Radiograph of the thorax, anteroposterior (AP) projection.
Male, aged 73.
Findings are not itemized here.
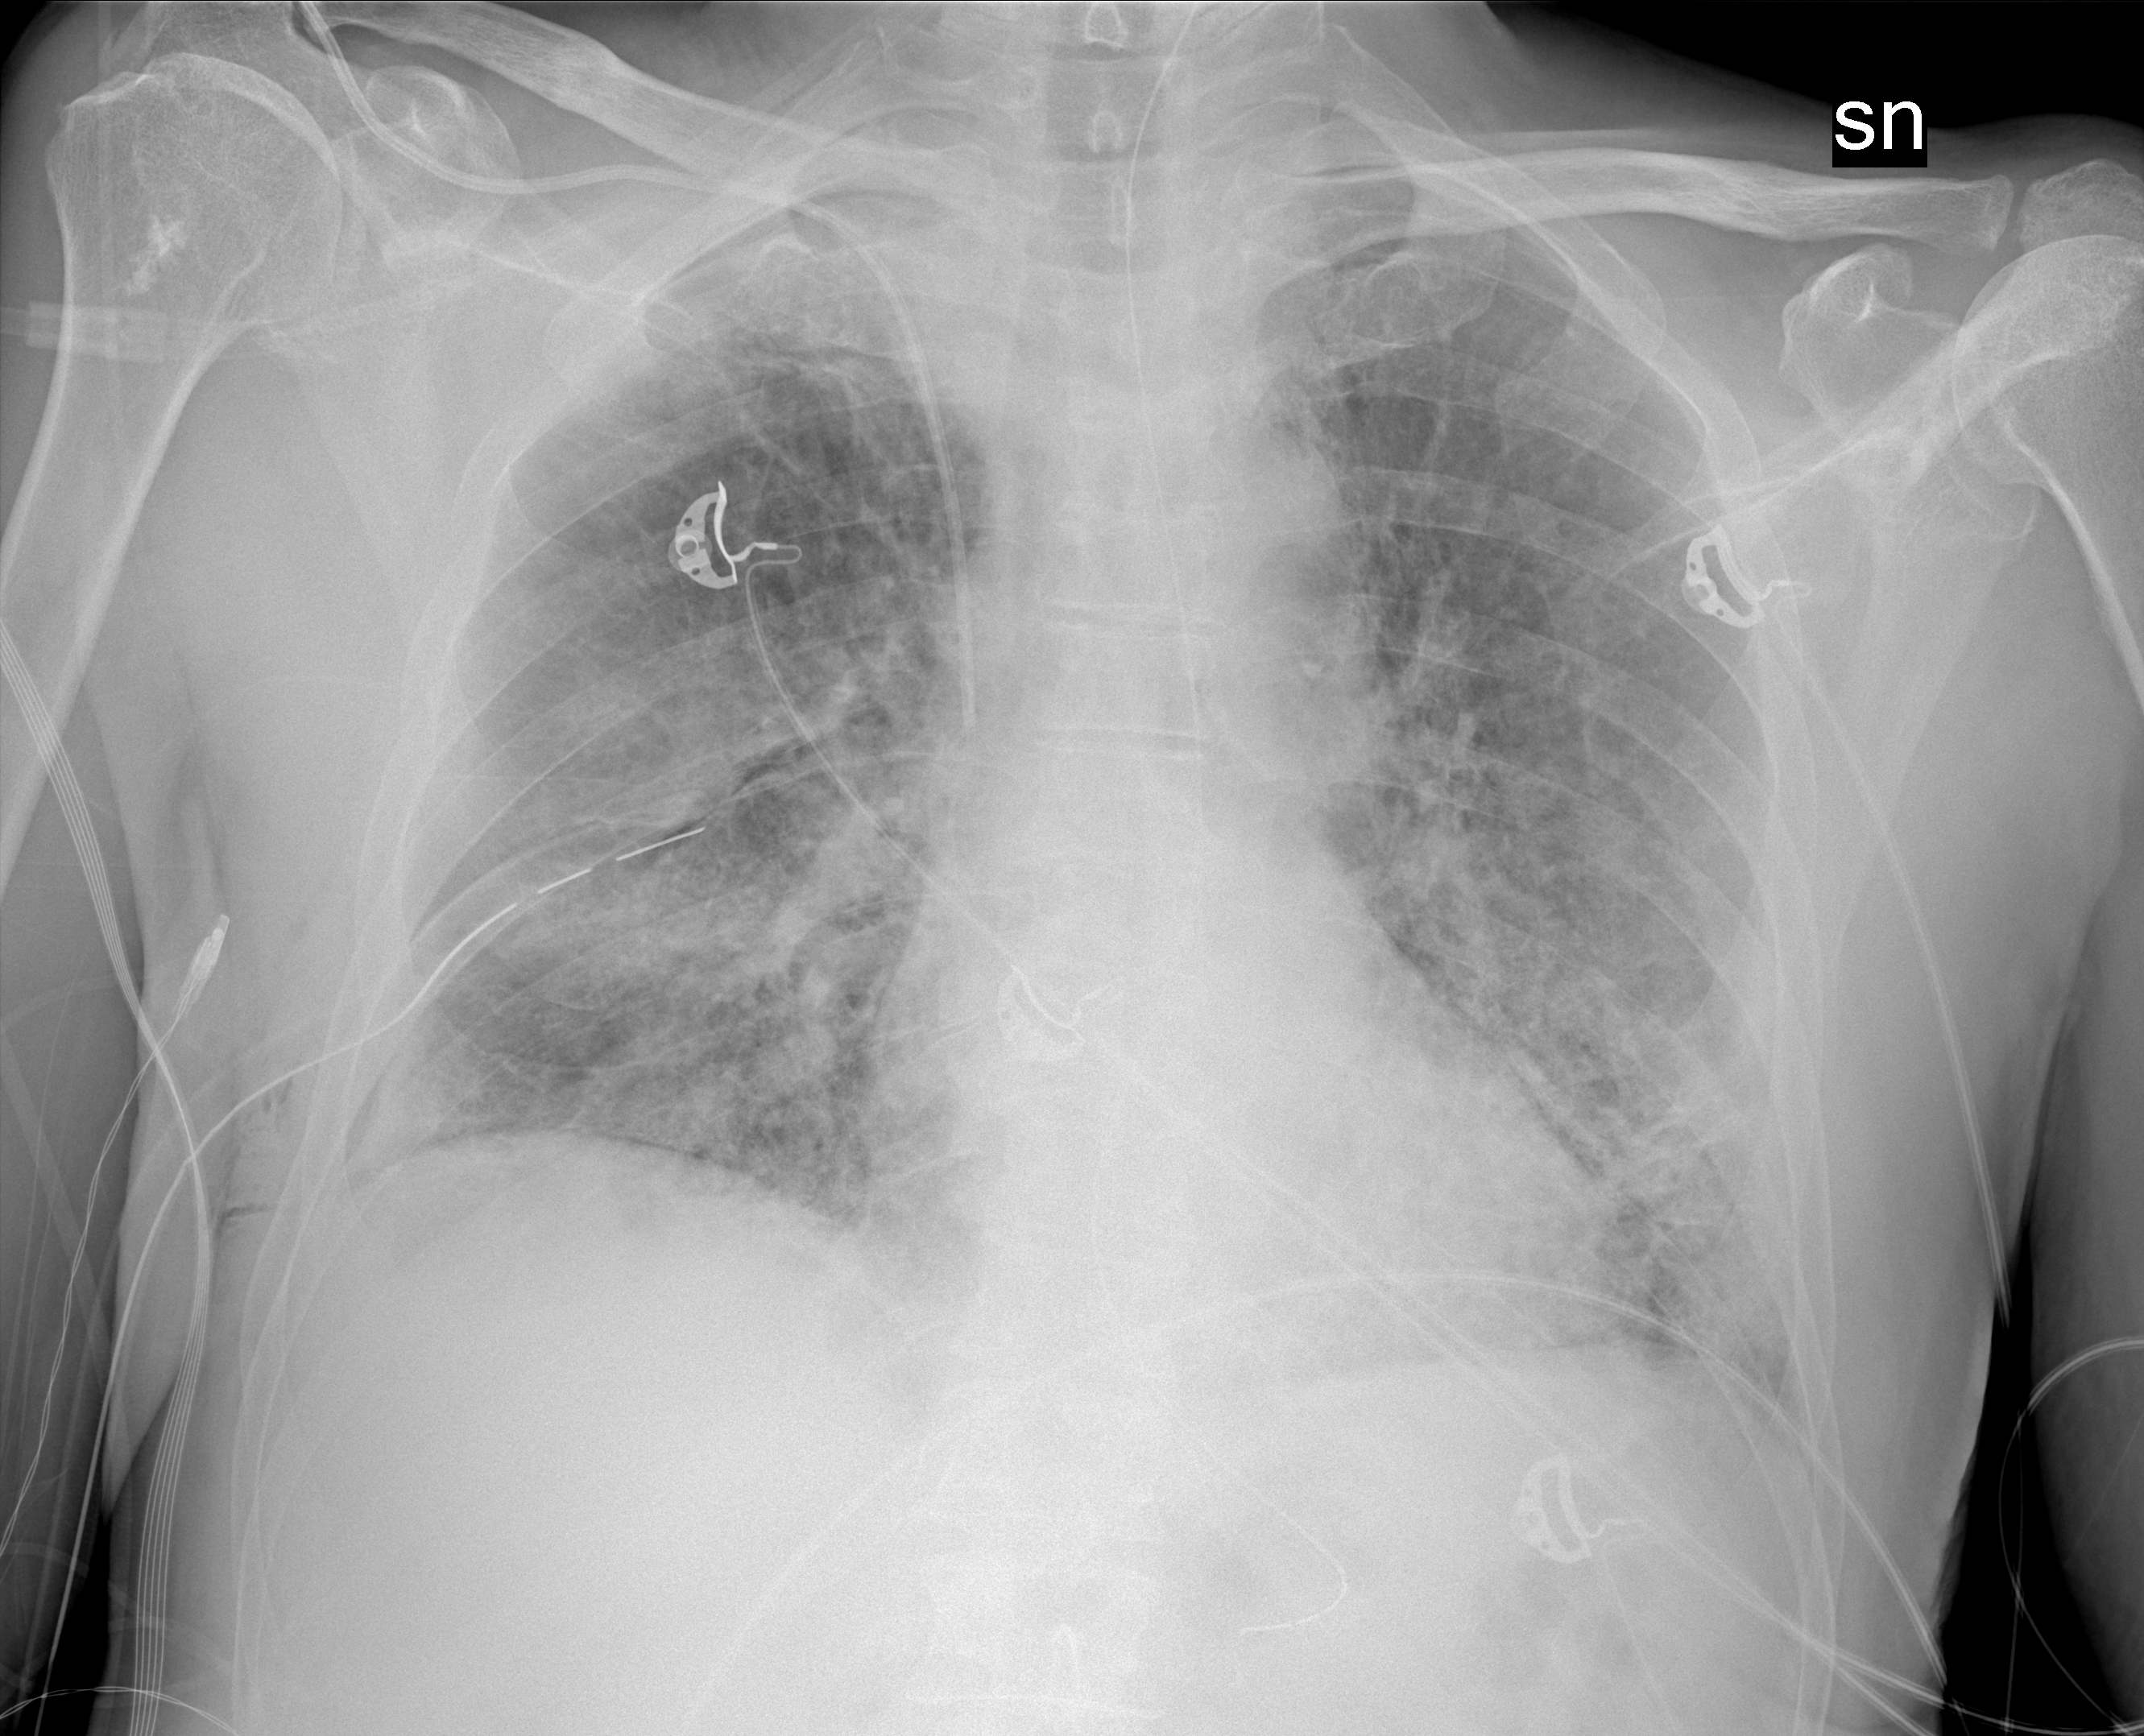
A nasopharyngeal swab confirmed SARS-CoV-2 infection in this patient.
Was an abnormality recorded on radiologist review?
Yes. On radiologist review, at least one radiological finding was present.